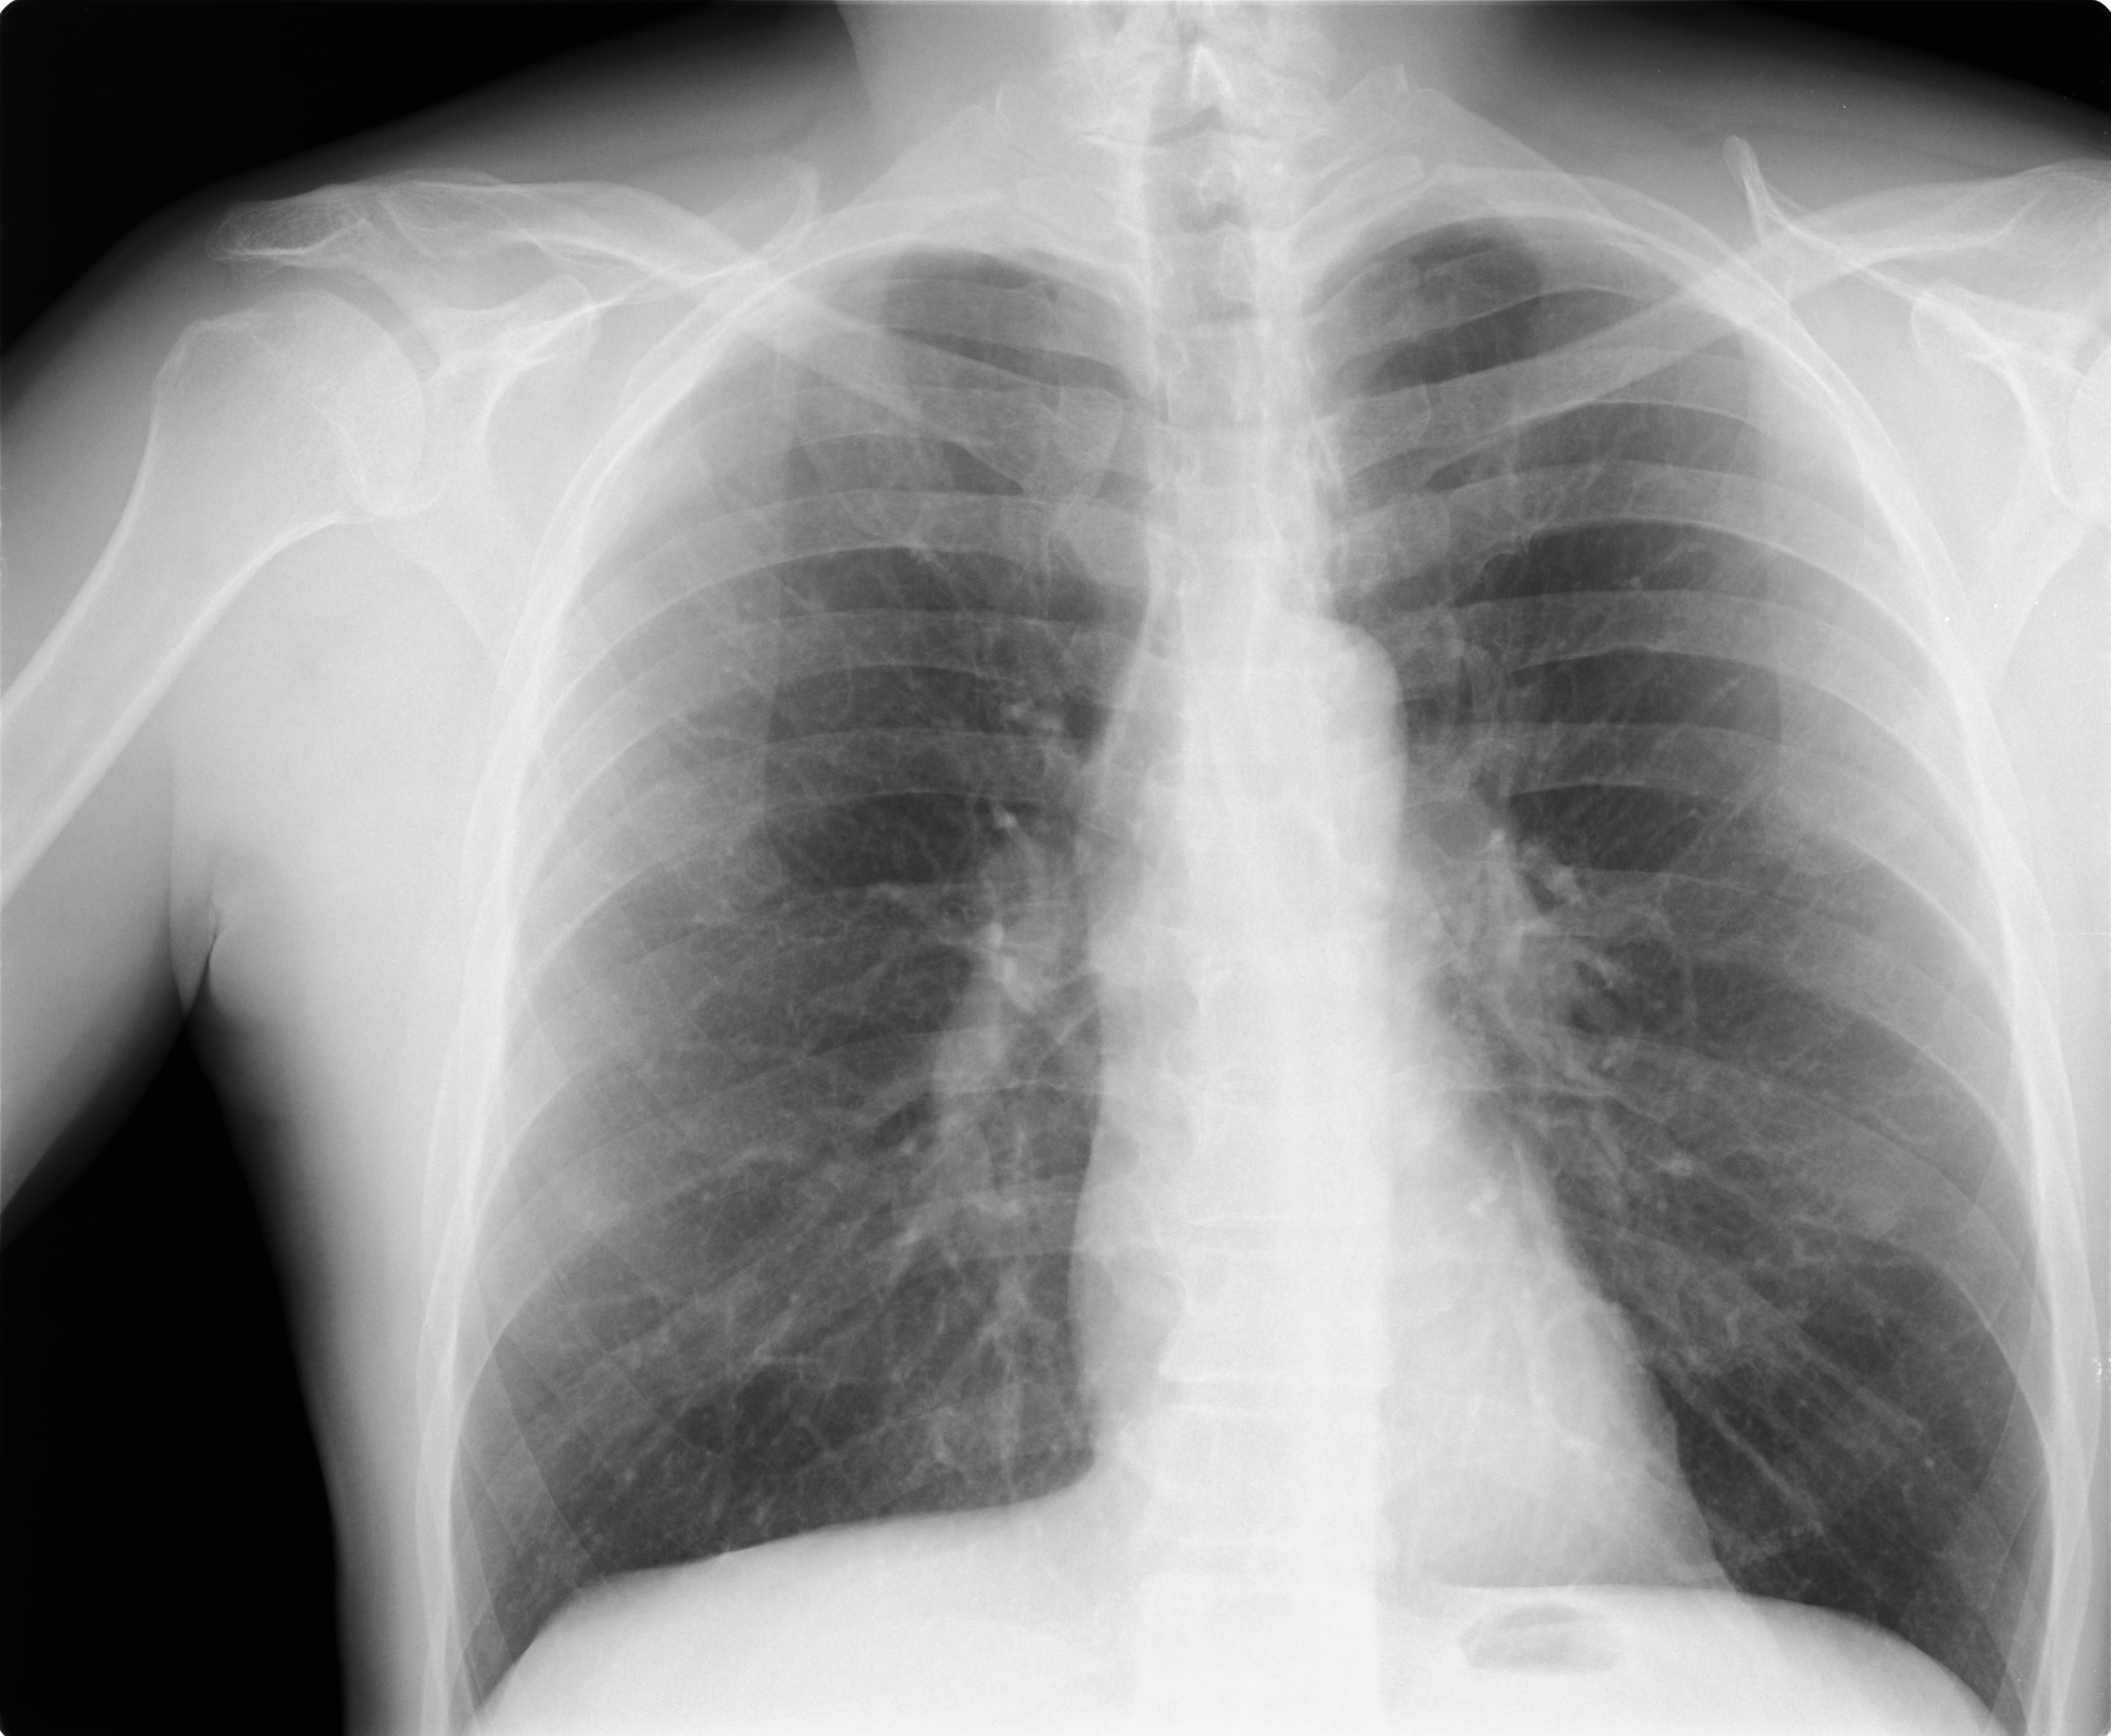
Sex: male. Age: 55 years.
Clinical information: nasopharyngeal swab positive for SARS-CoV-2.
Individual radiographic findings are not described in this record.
Chest X-ray (CXR).
Review by radiologists found no apparent lung pathology.